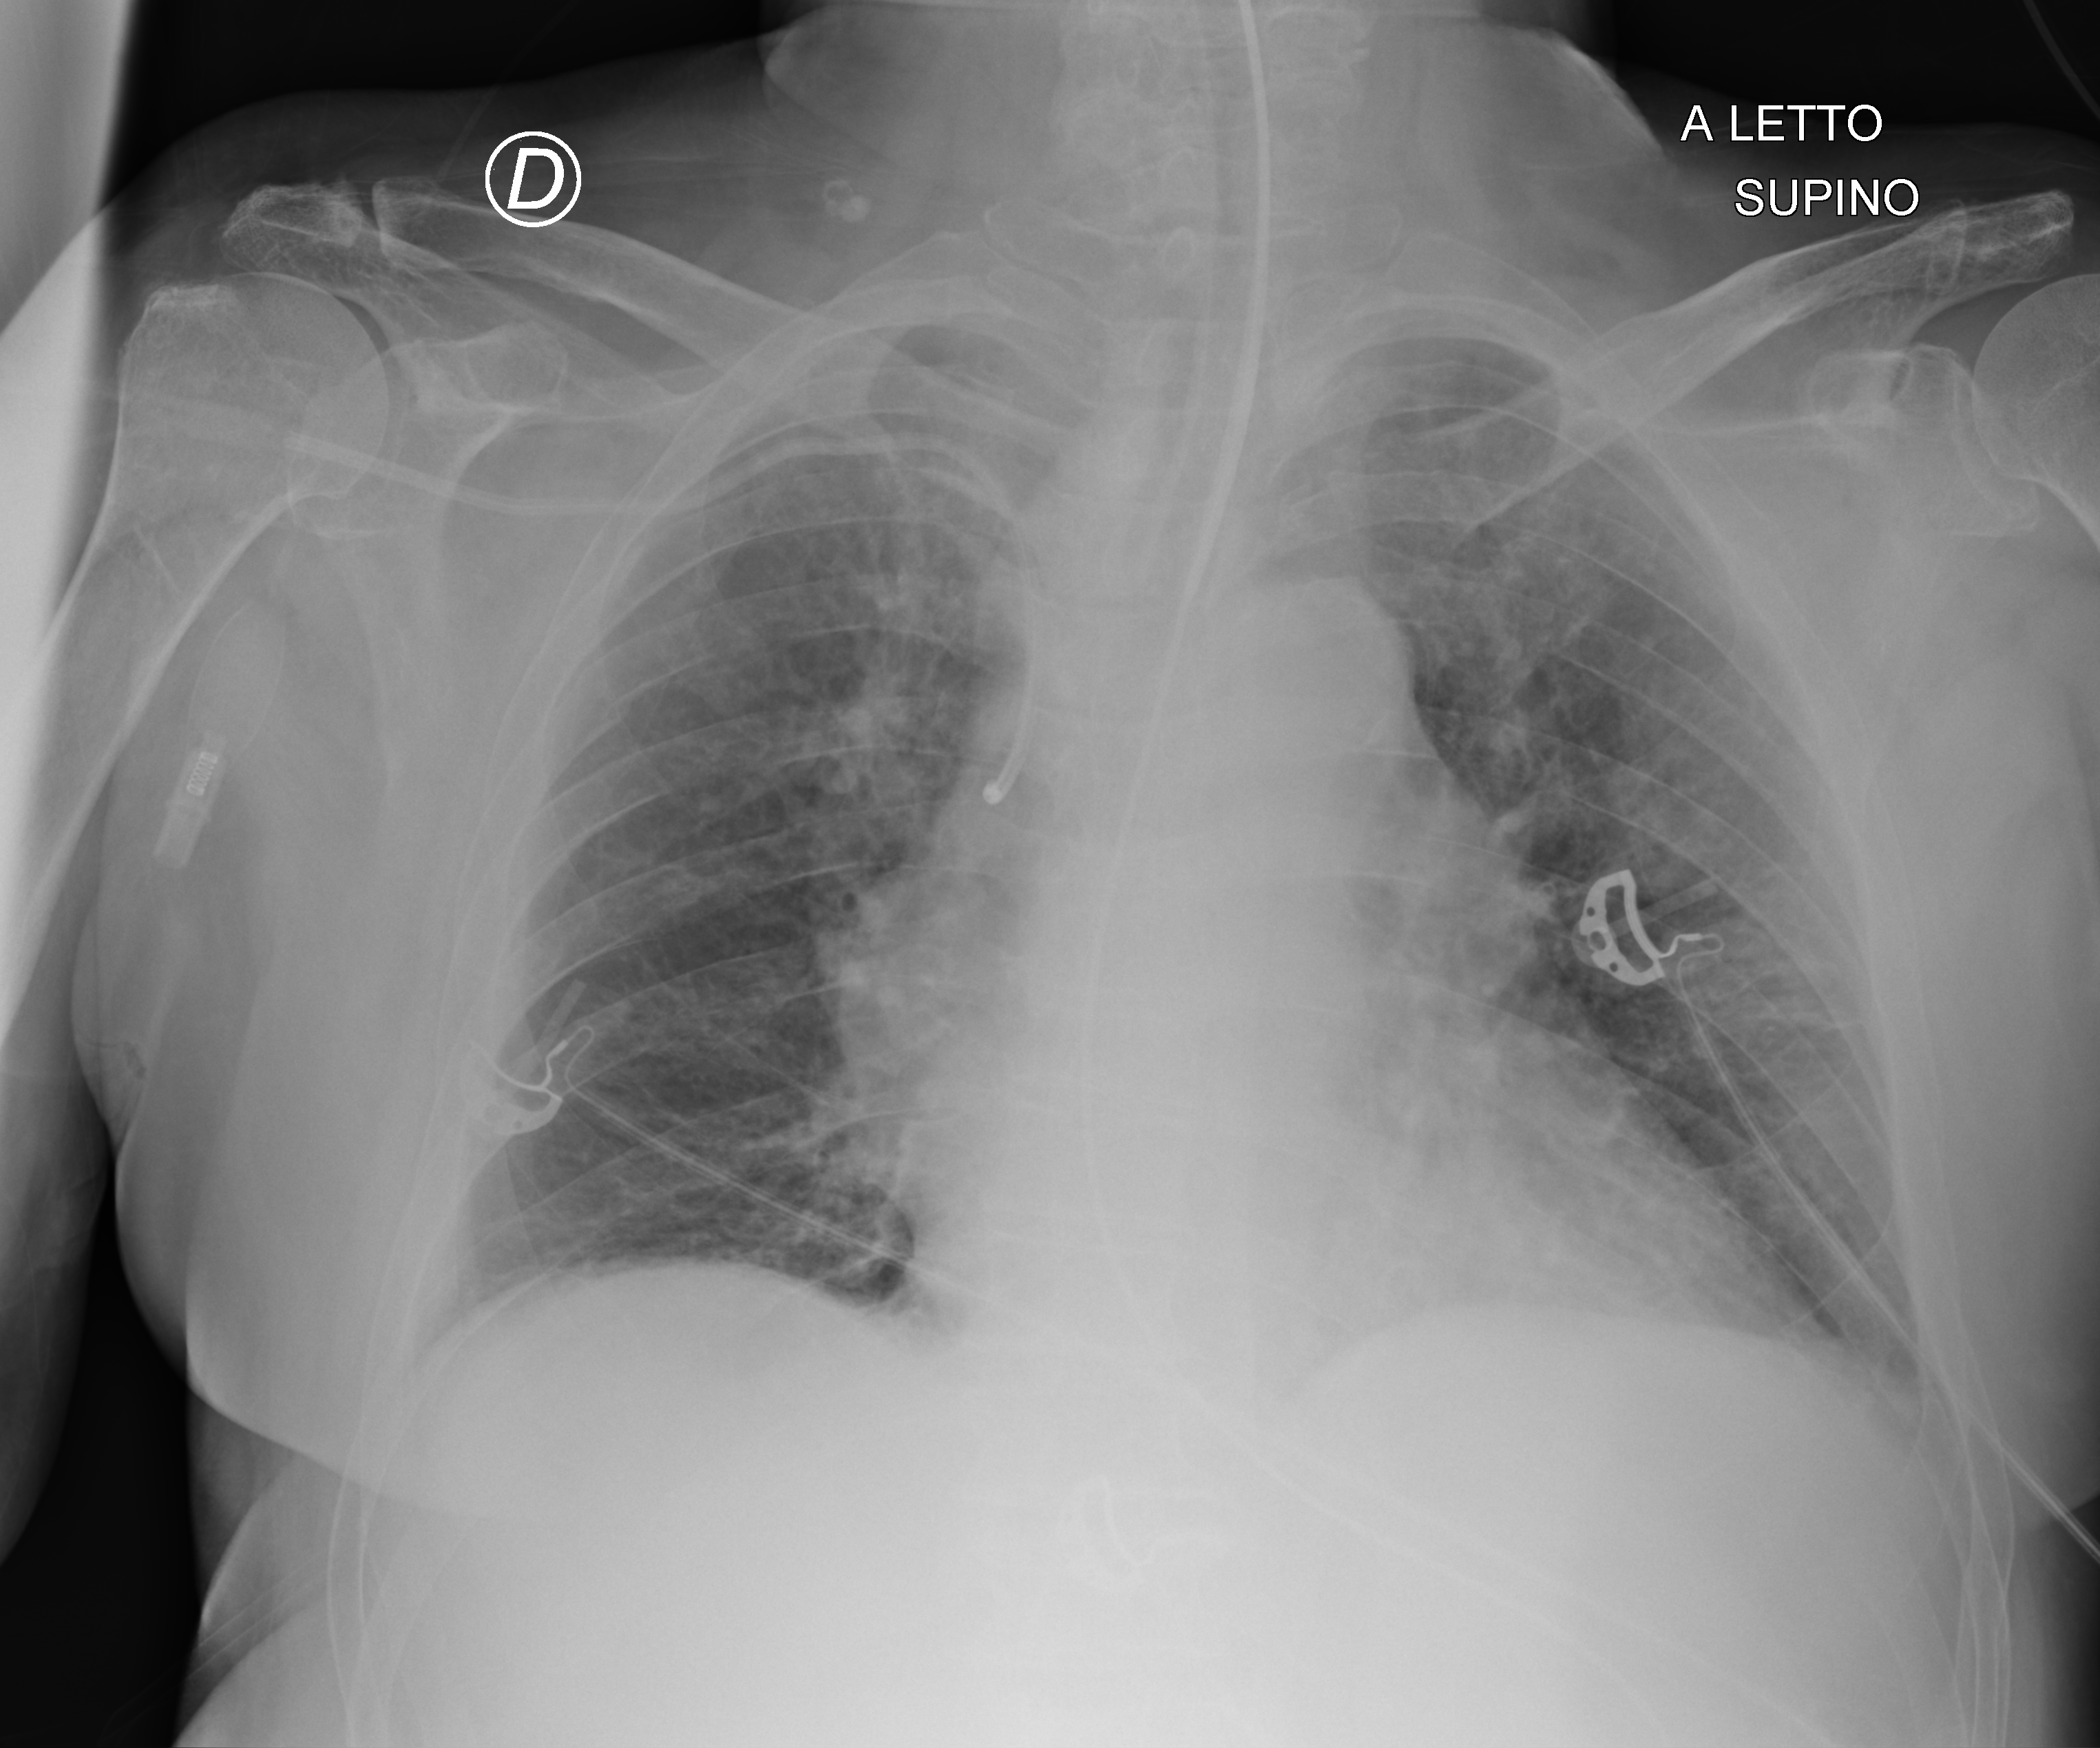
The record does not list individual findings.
Chest radiograph, anteroposterior (AP) view.
The nasopharyngeal swab was negative for SARS-CoV-2.
The examination was classed as showing a radiological finding.